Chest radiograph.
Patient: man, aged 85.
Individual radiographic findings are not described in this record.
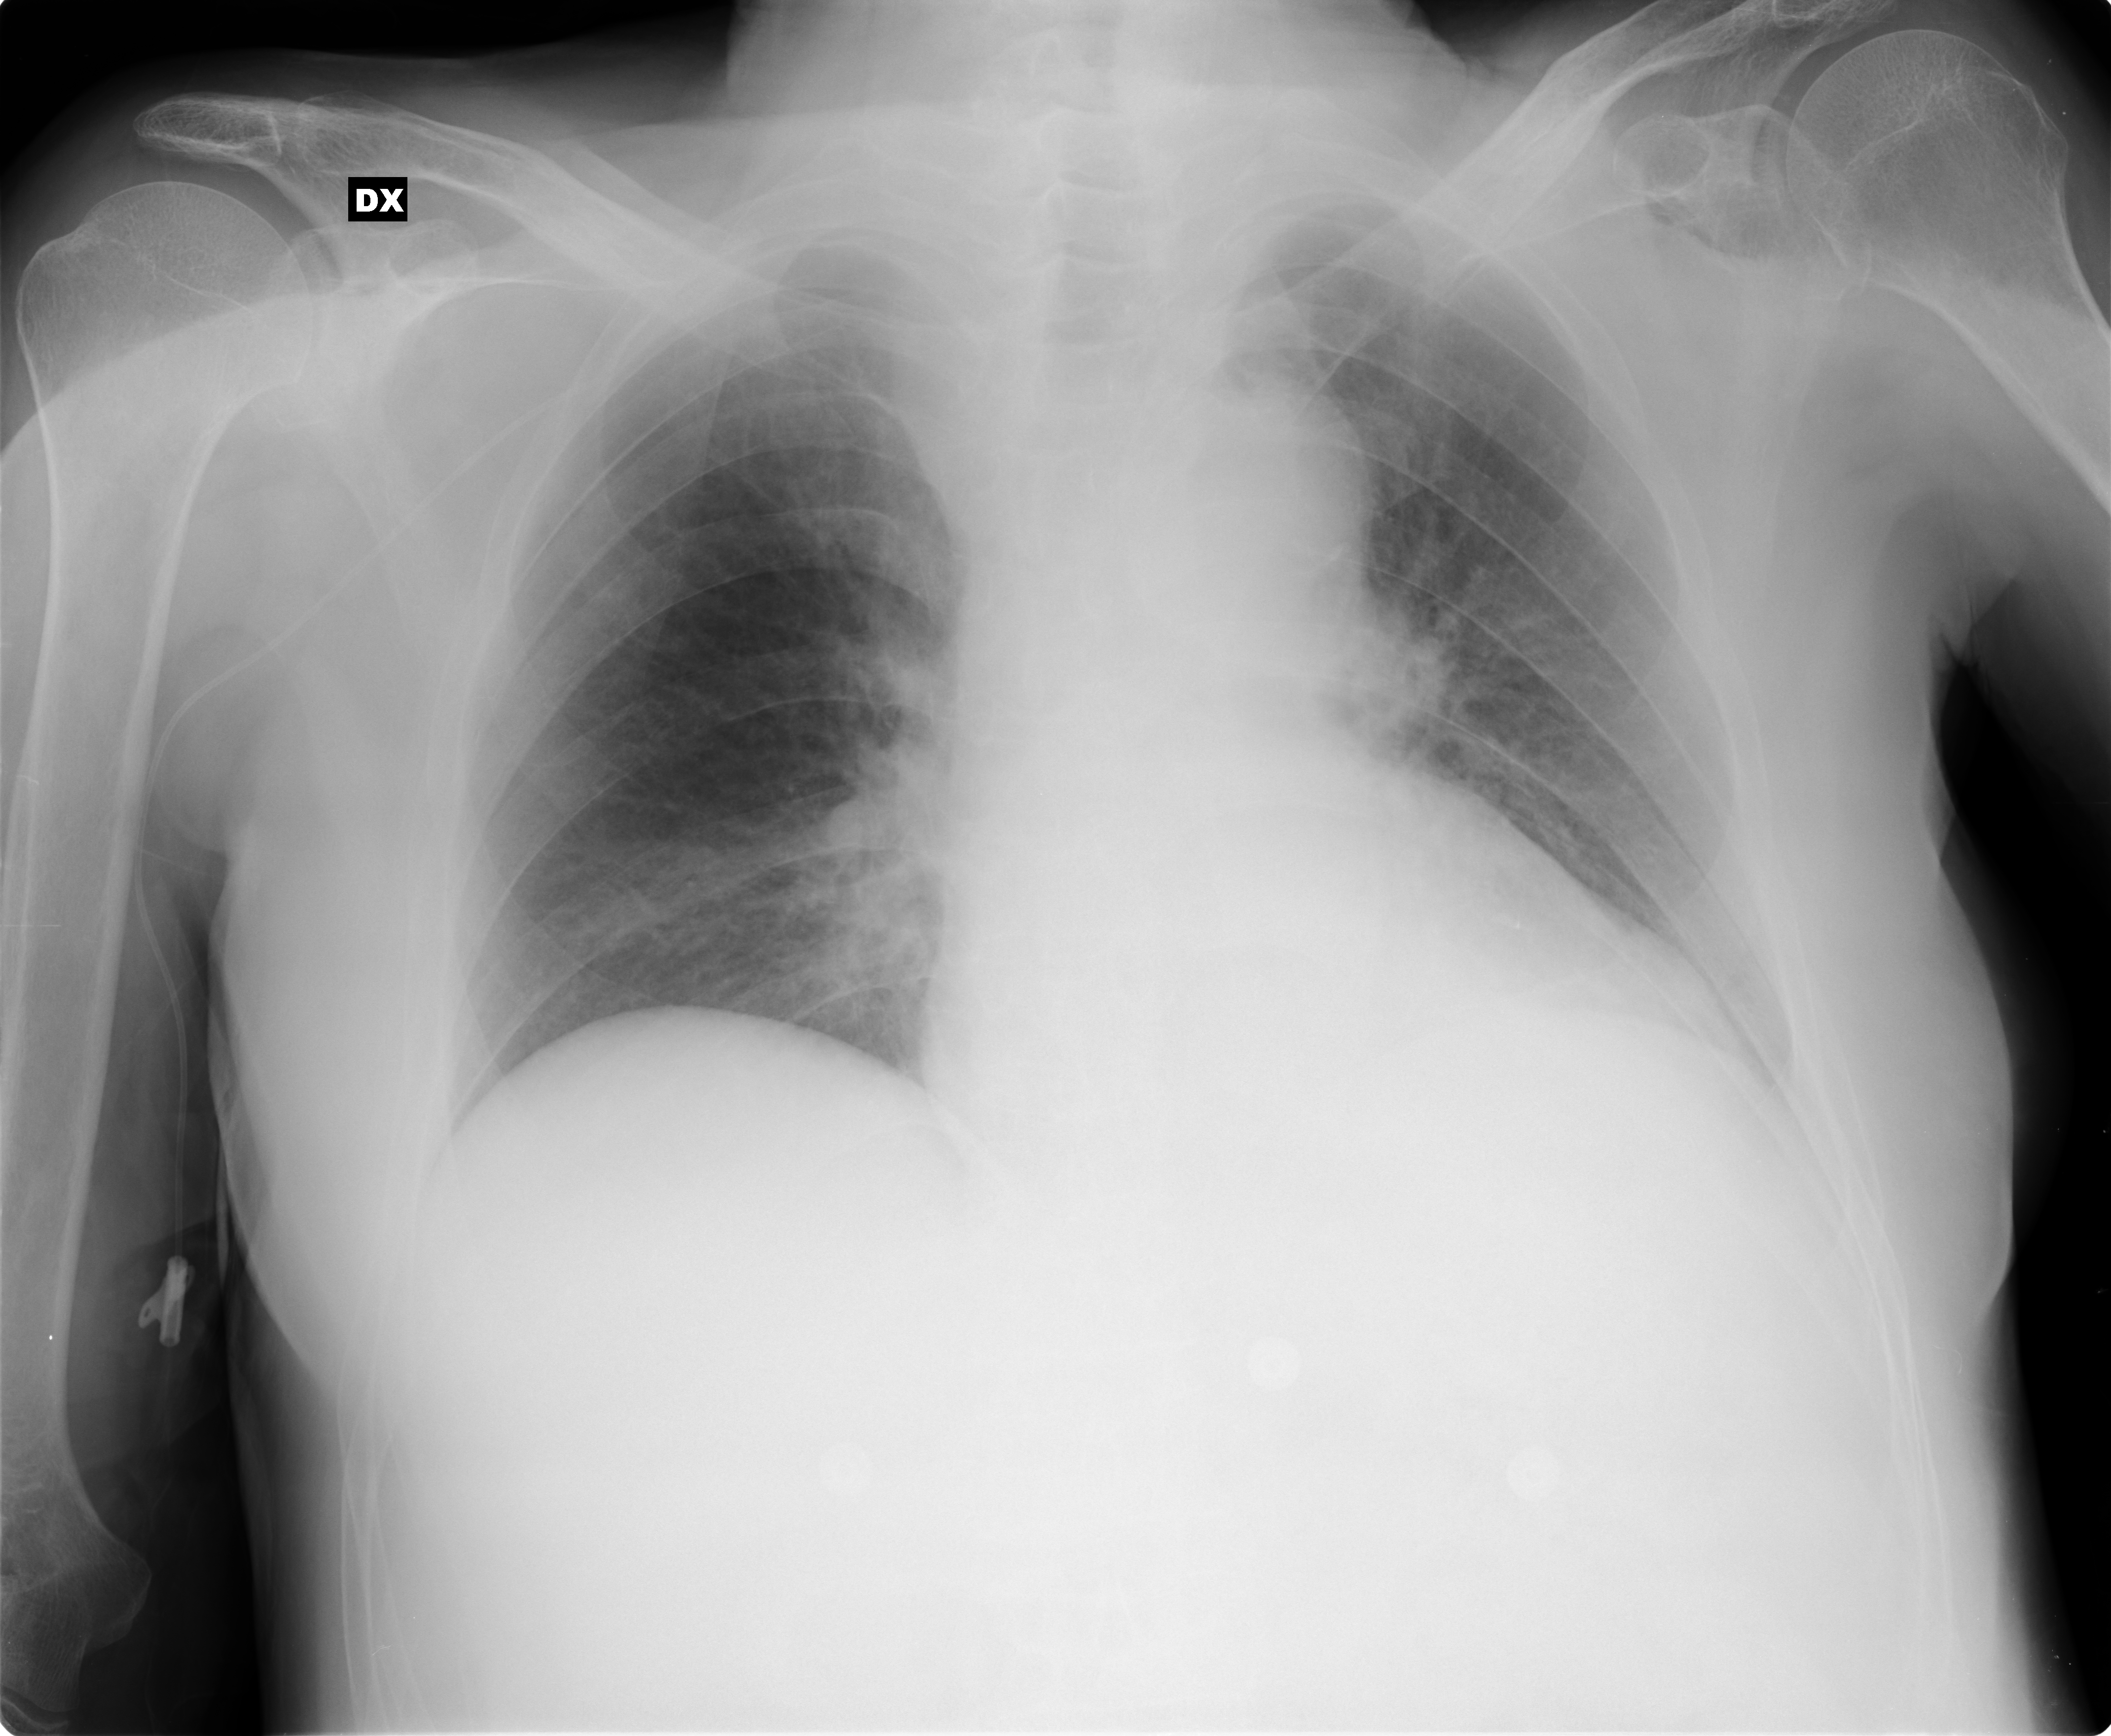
Laboratory testing of a nasopharyngeal swab was negative for SARS-CoV-2.